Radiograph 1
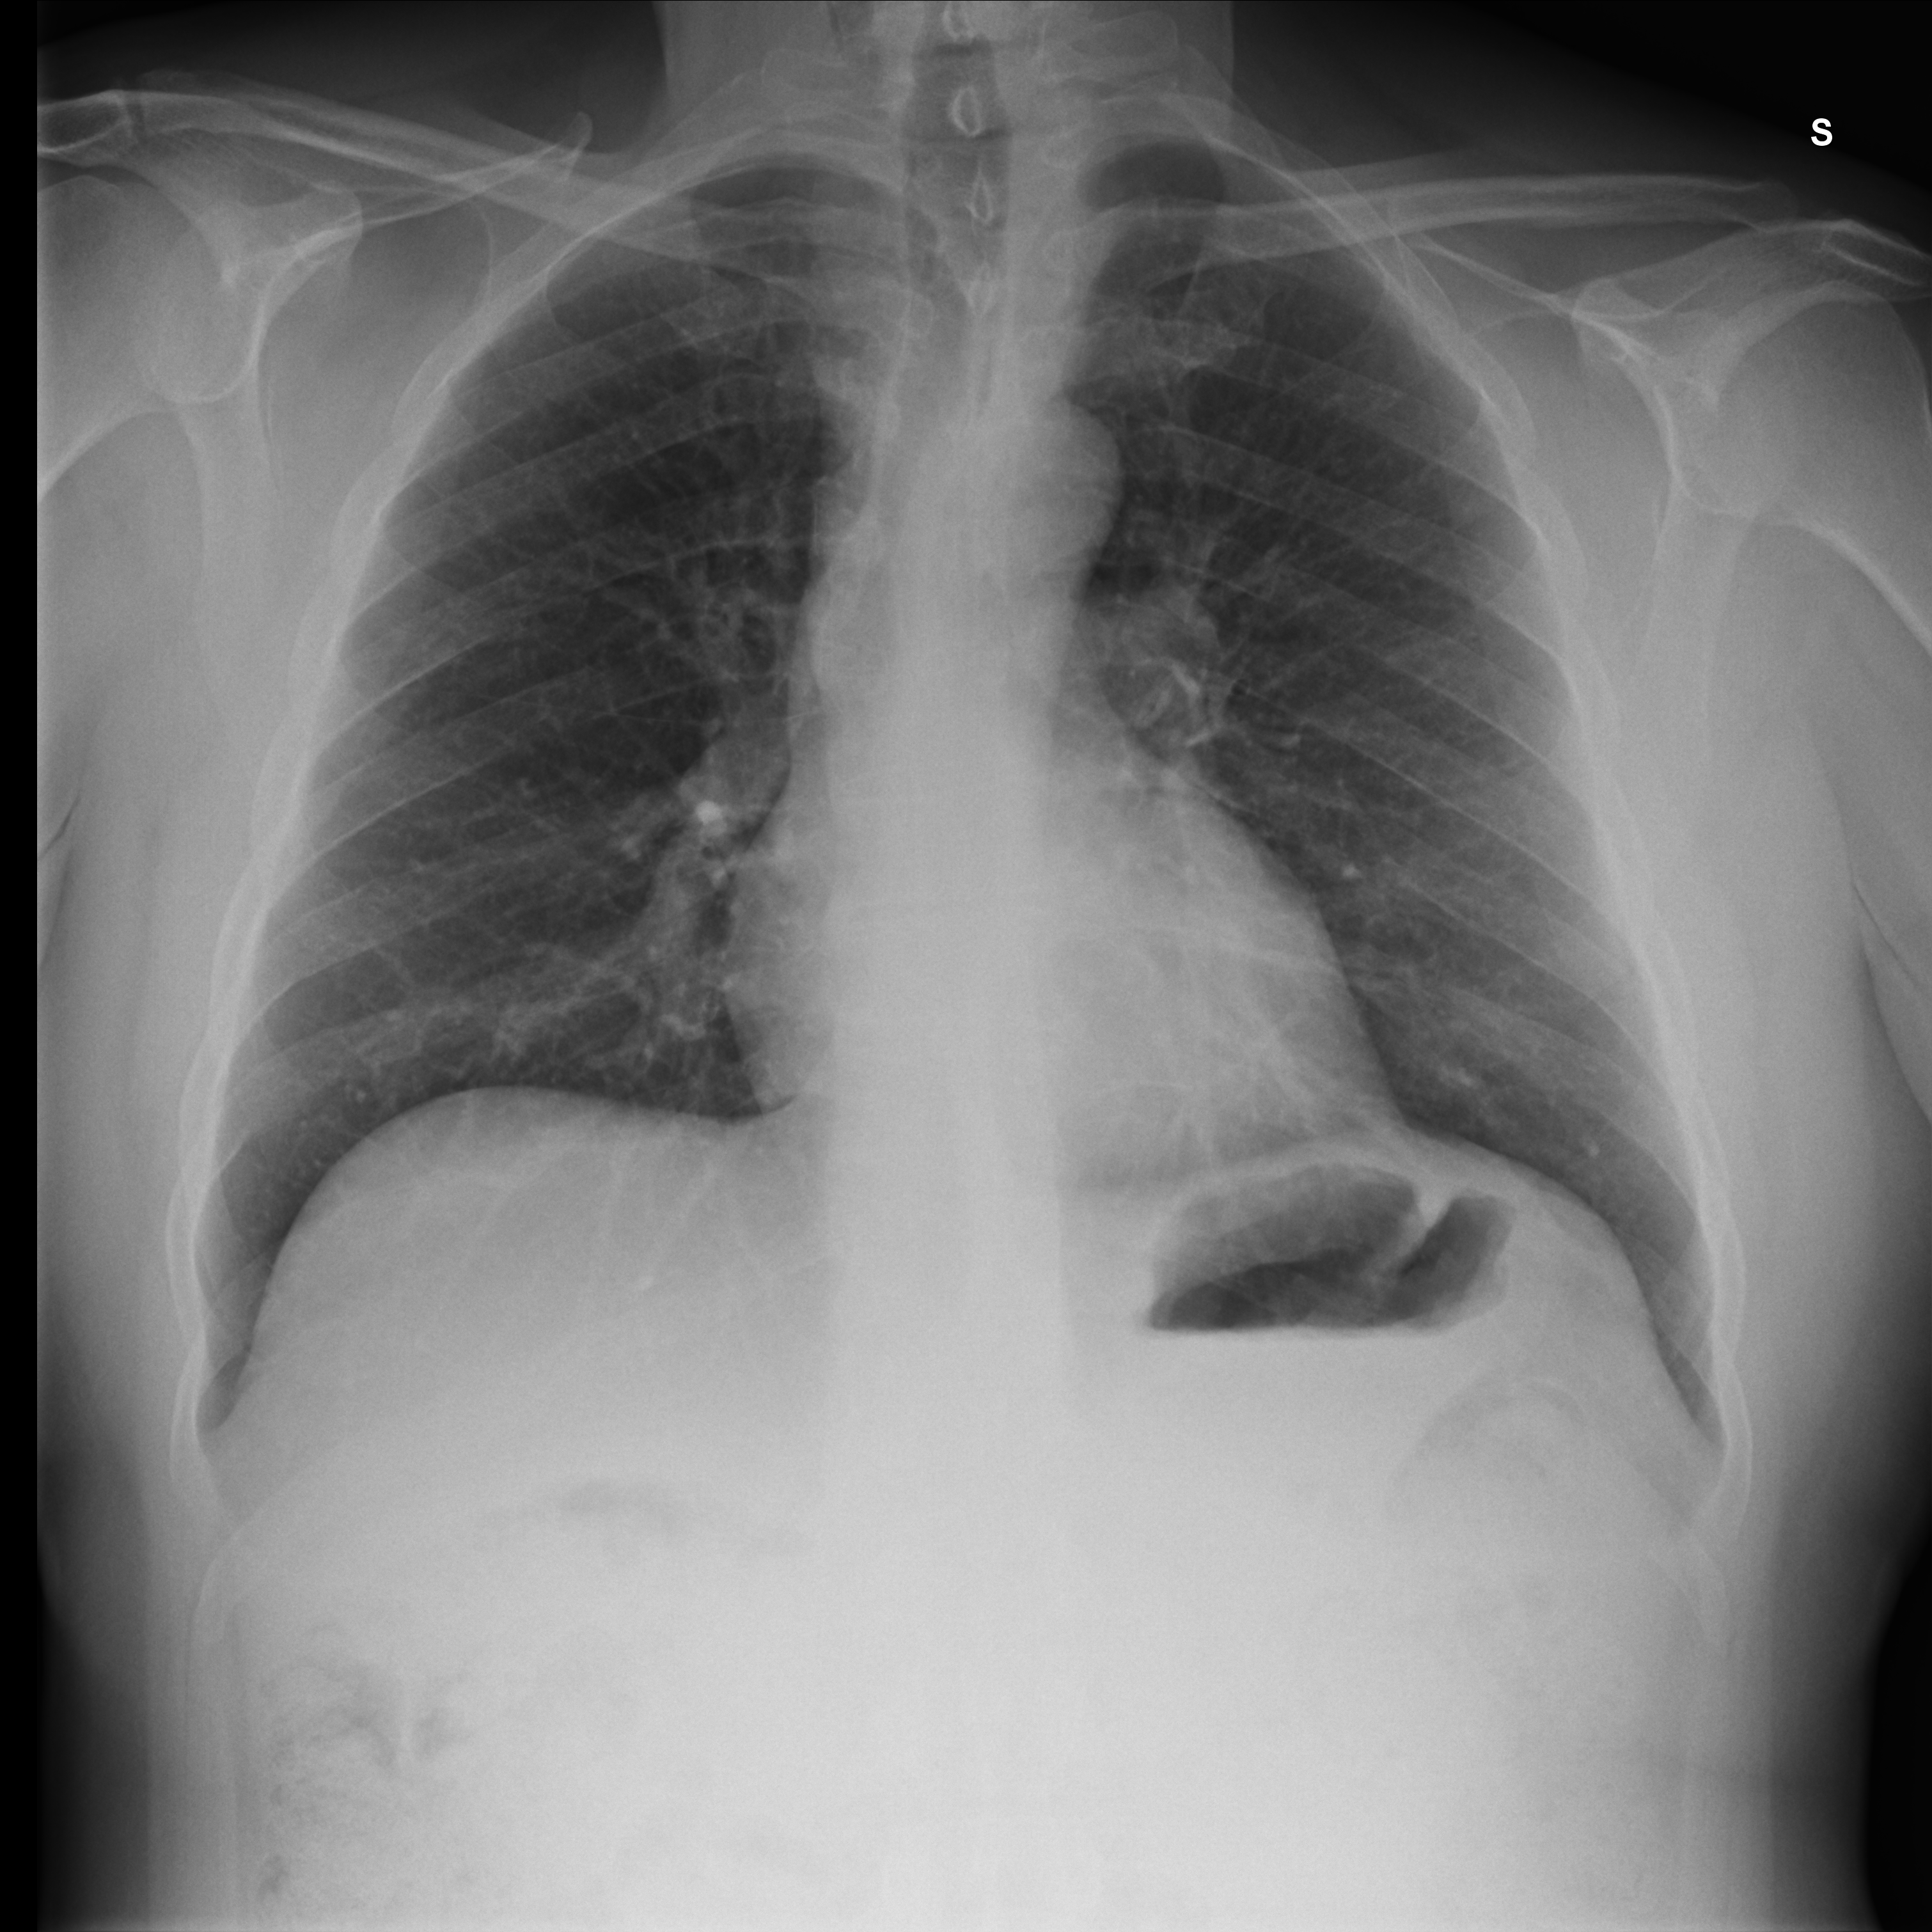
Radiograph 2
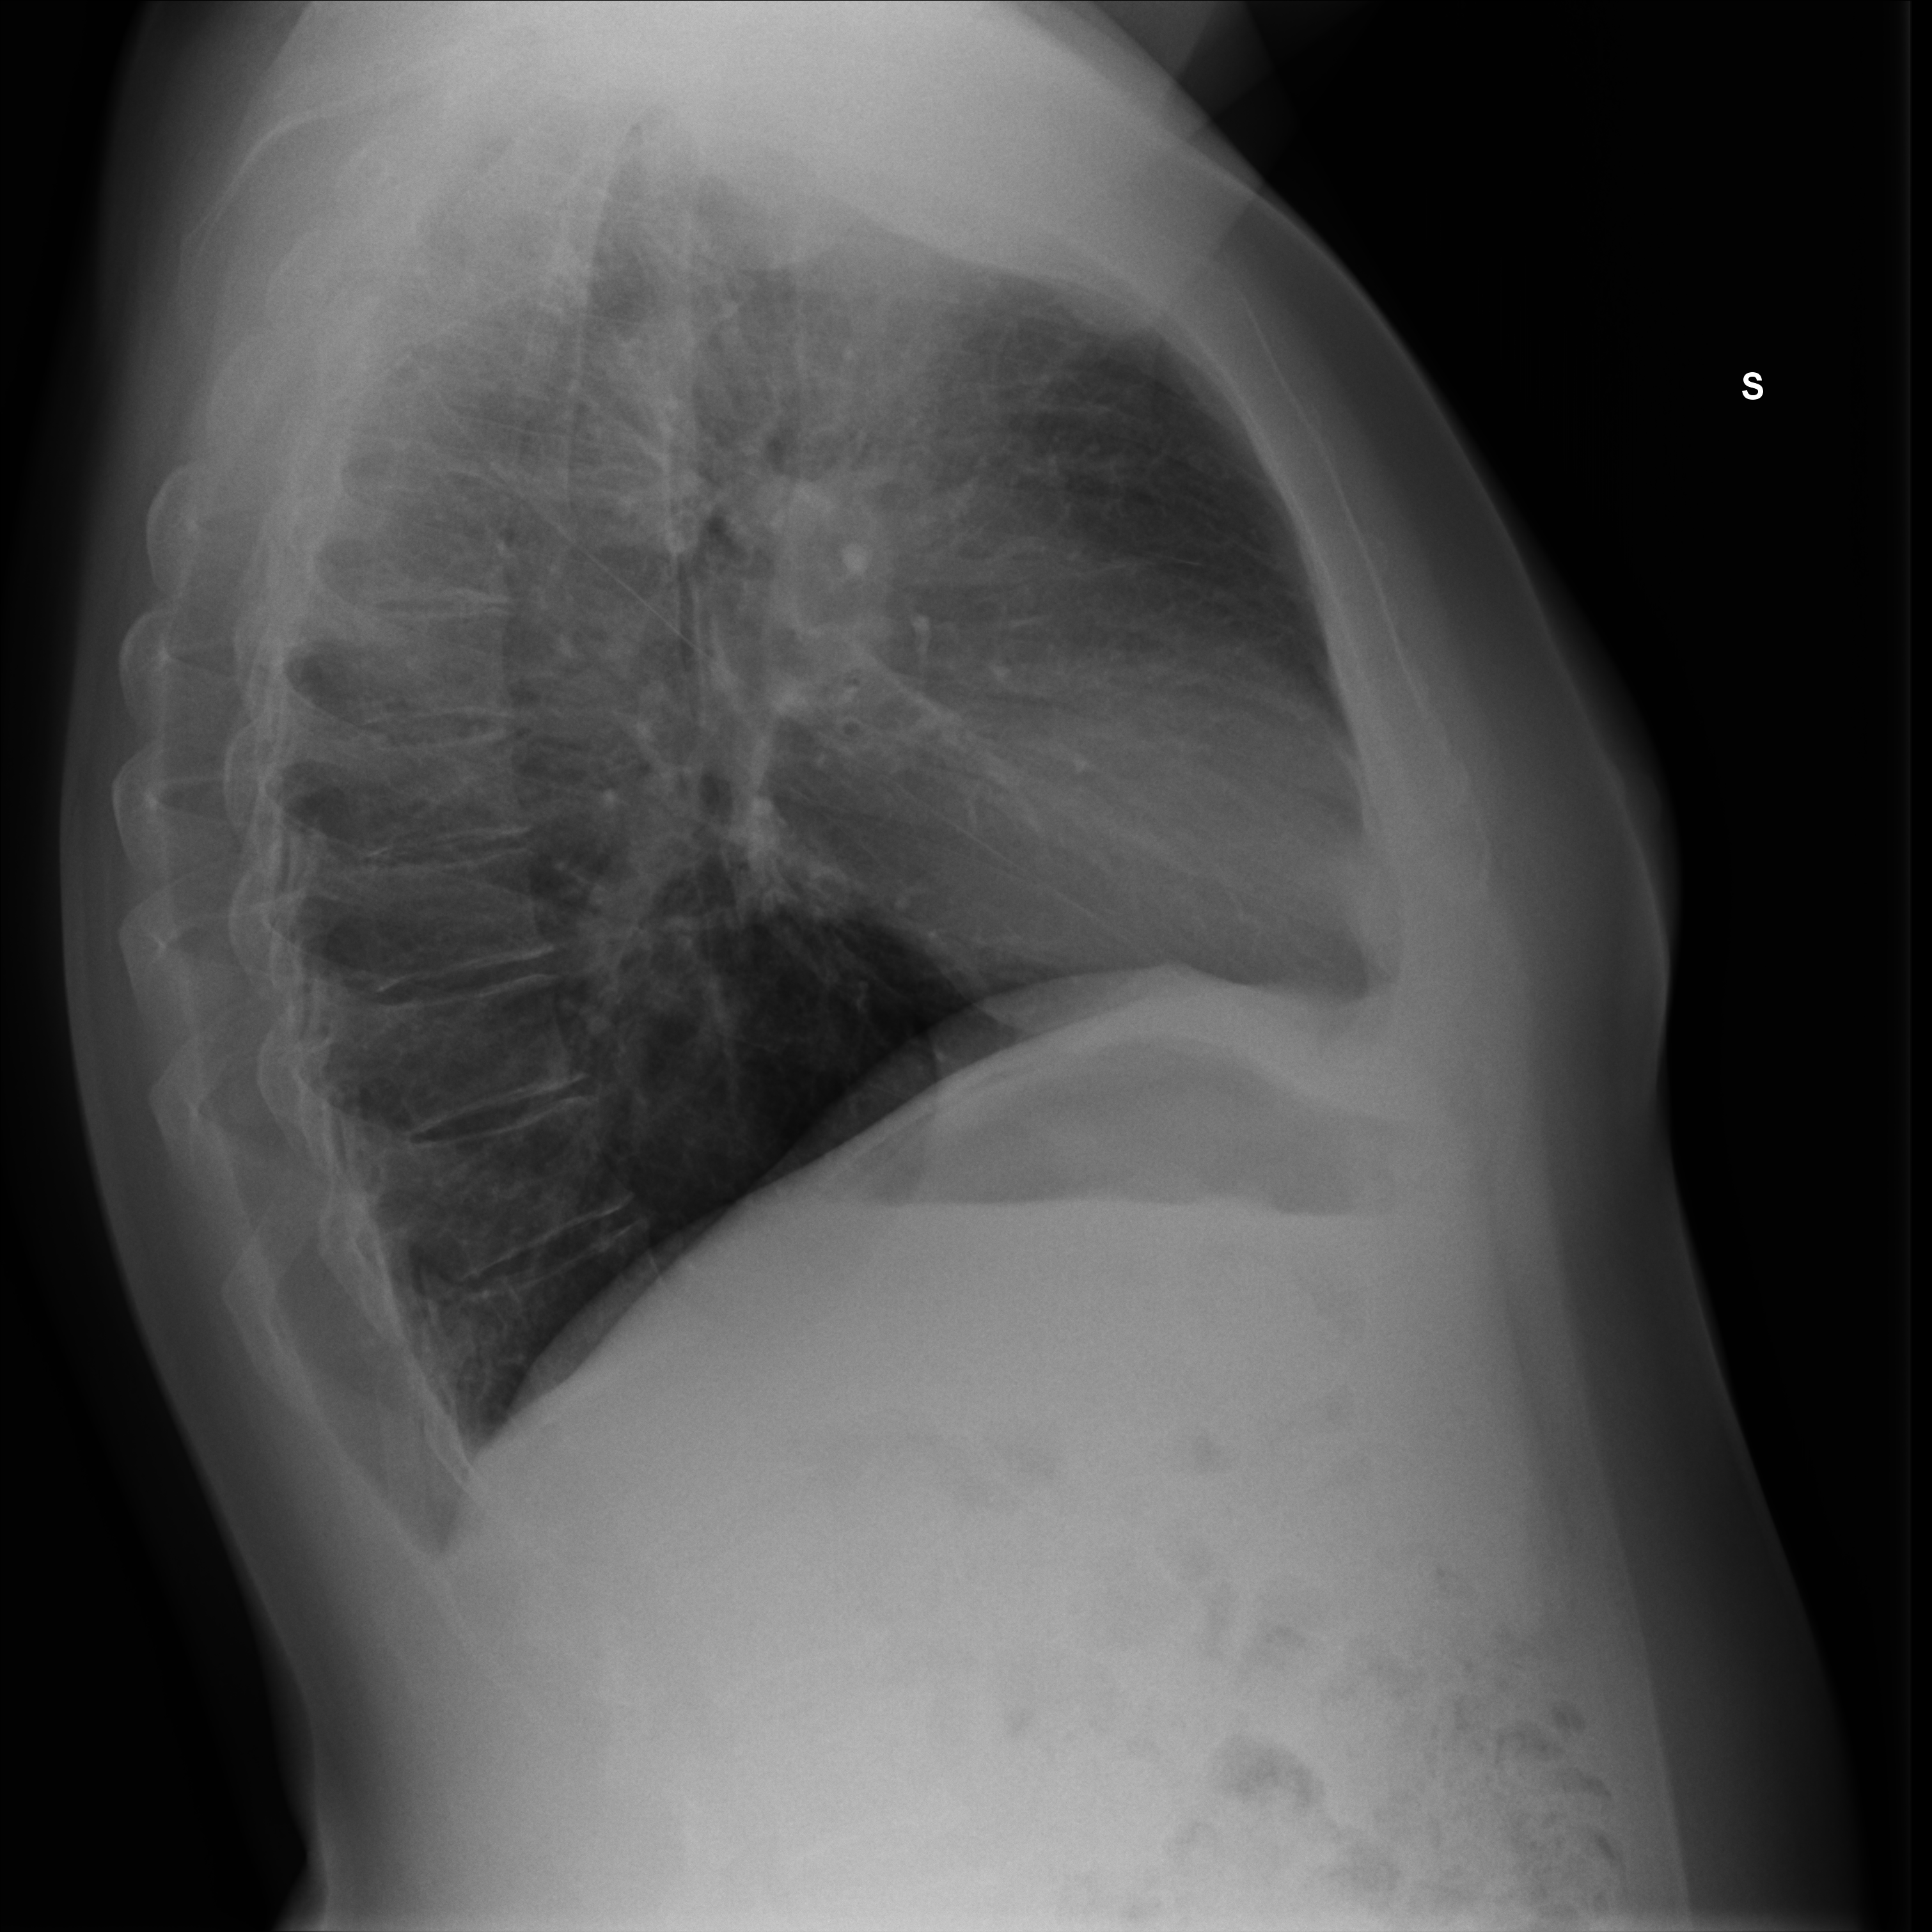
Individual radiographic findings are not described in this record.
Two chest films of the same patient: PA (Radiograph 1), lateral (Radiograph 2).
SARS-CoV-2 swab:
Negative.
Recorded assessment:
No apparent lung finding recorded.